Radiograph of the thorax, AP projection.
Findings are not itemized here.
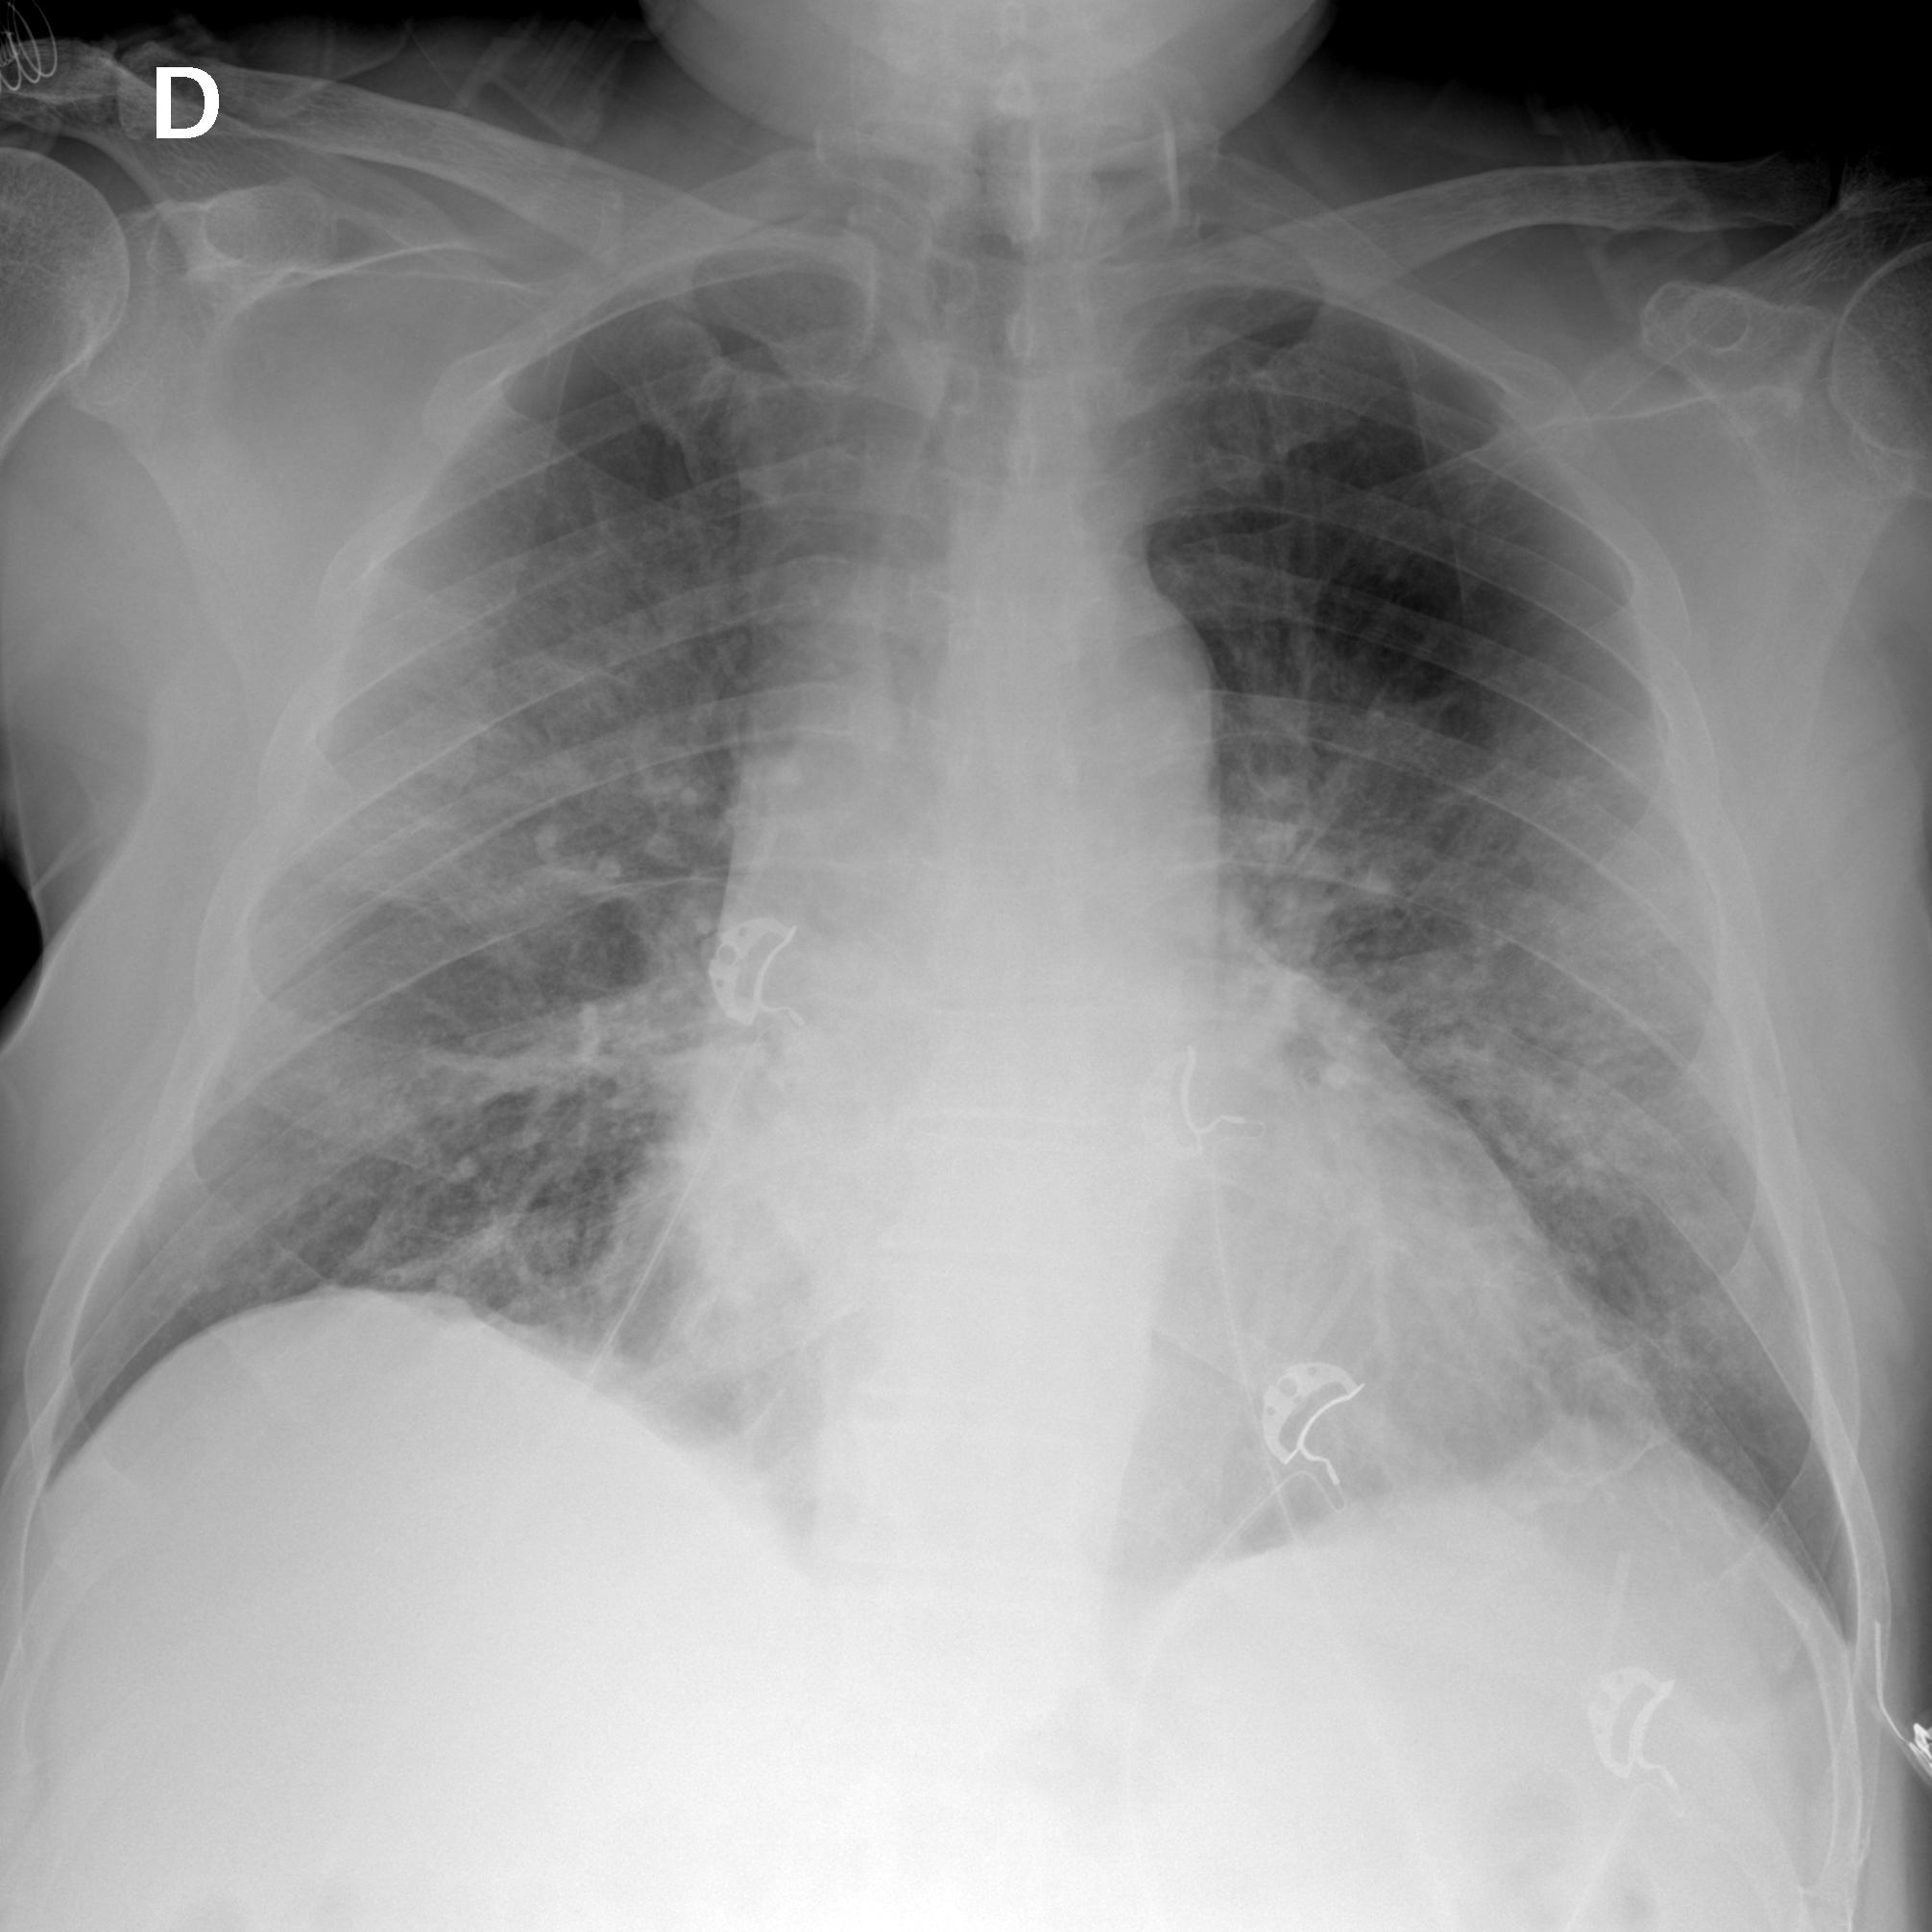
Laboratory testing of a nasopharyngeal swab was positive for SARS-CoV-2.